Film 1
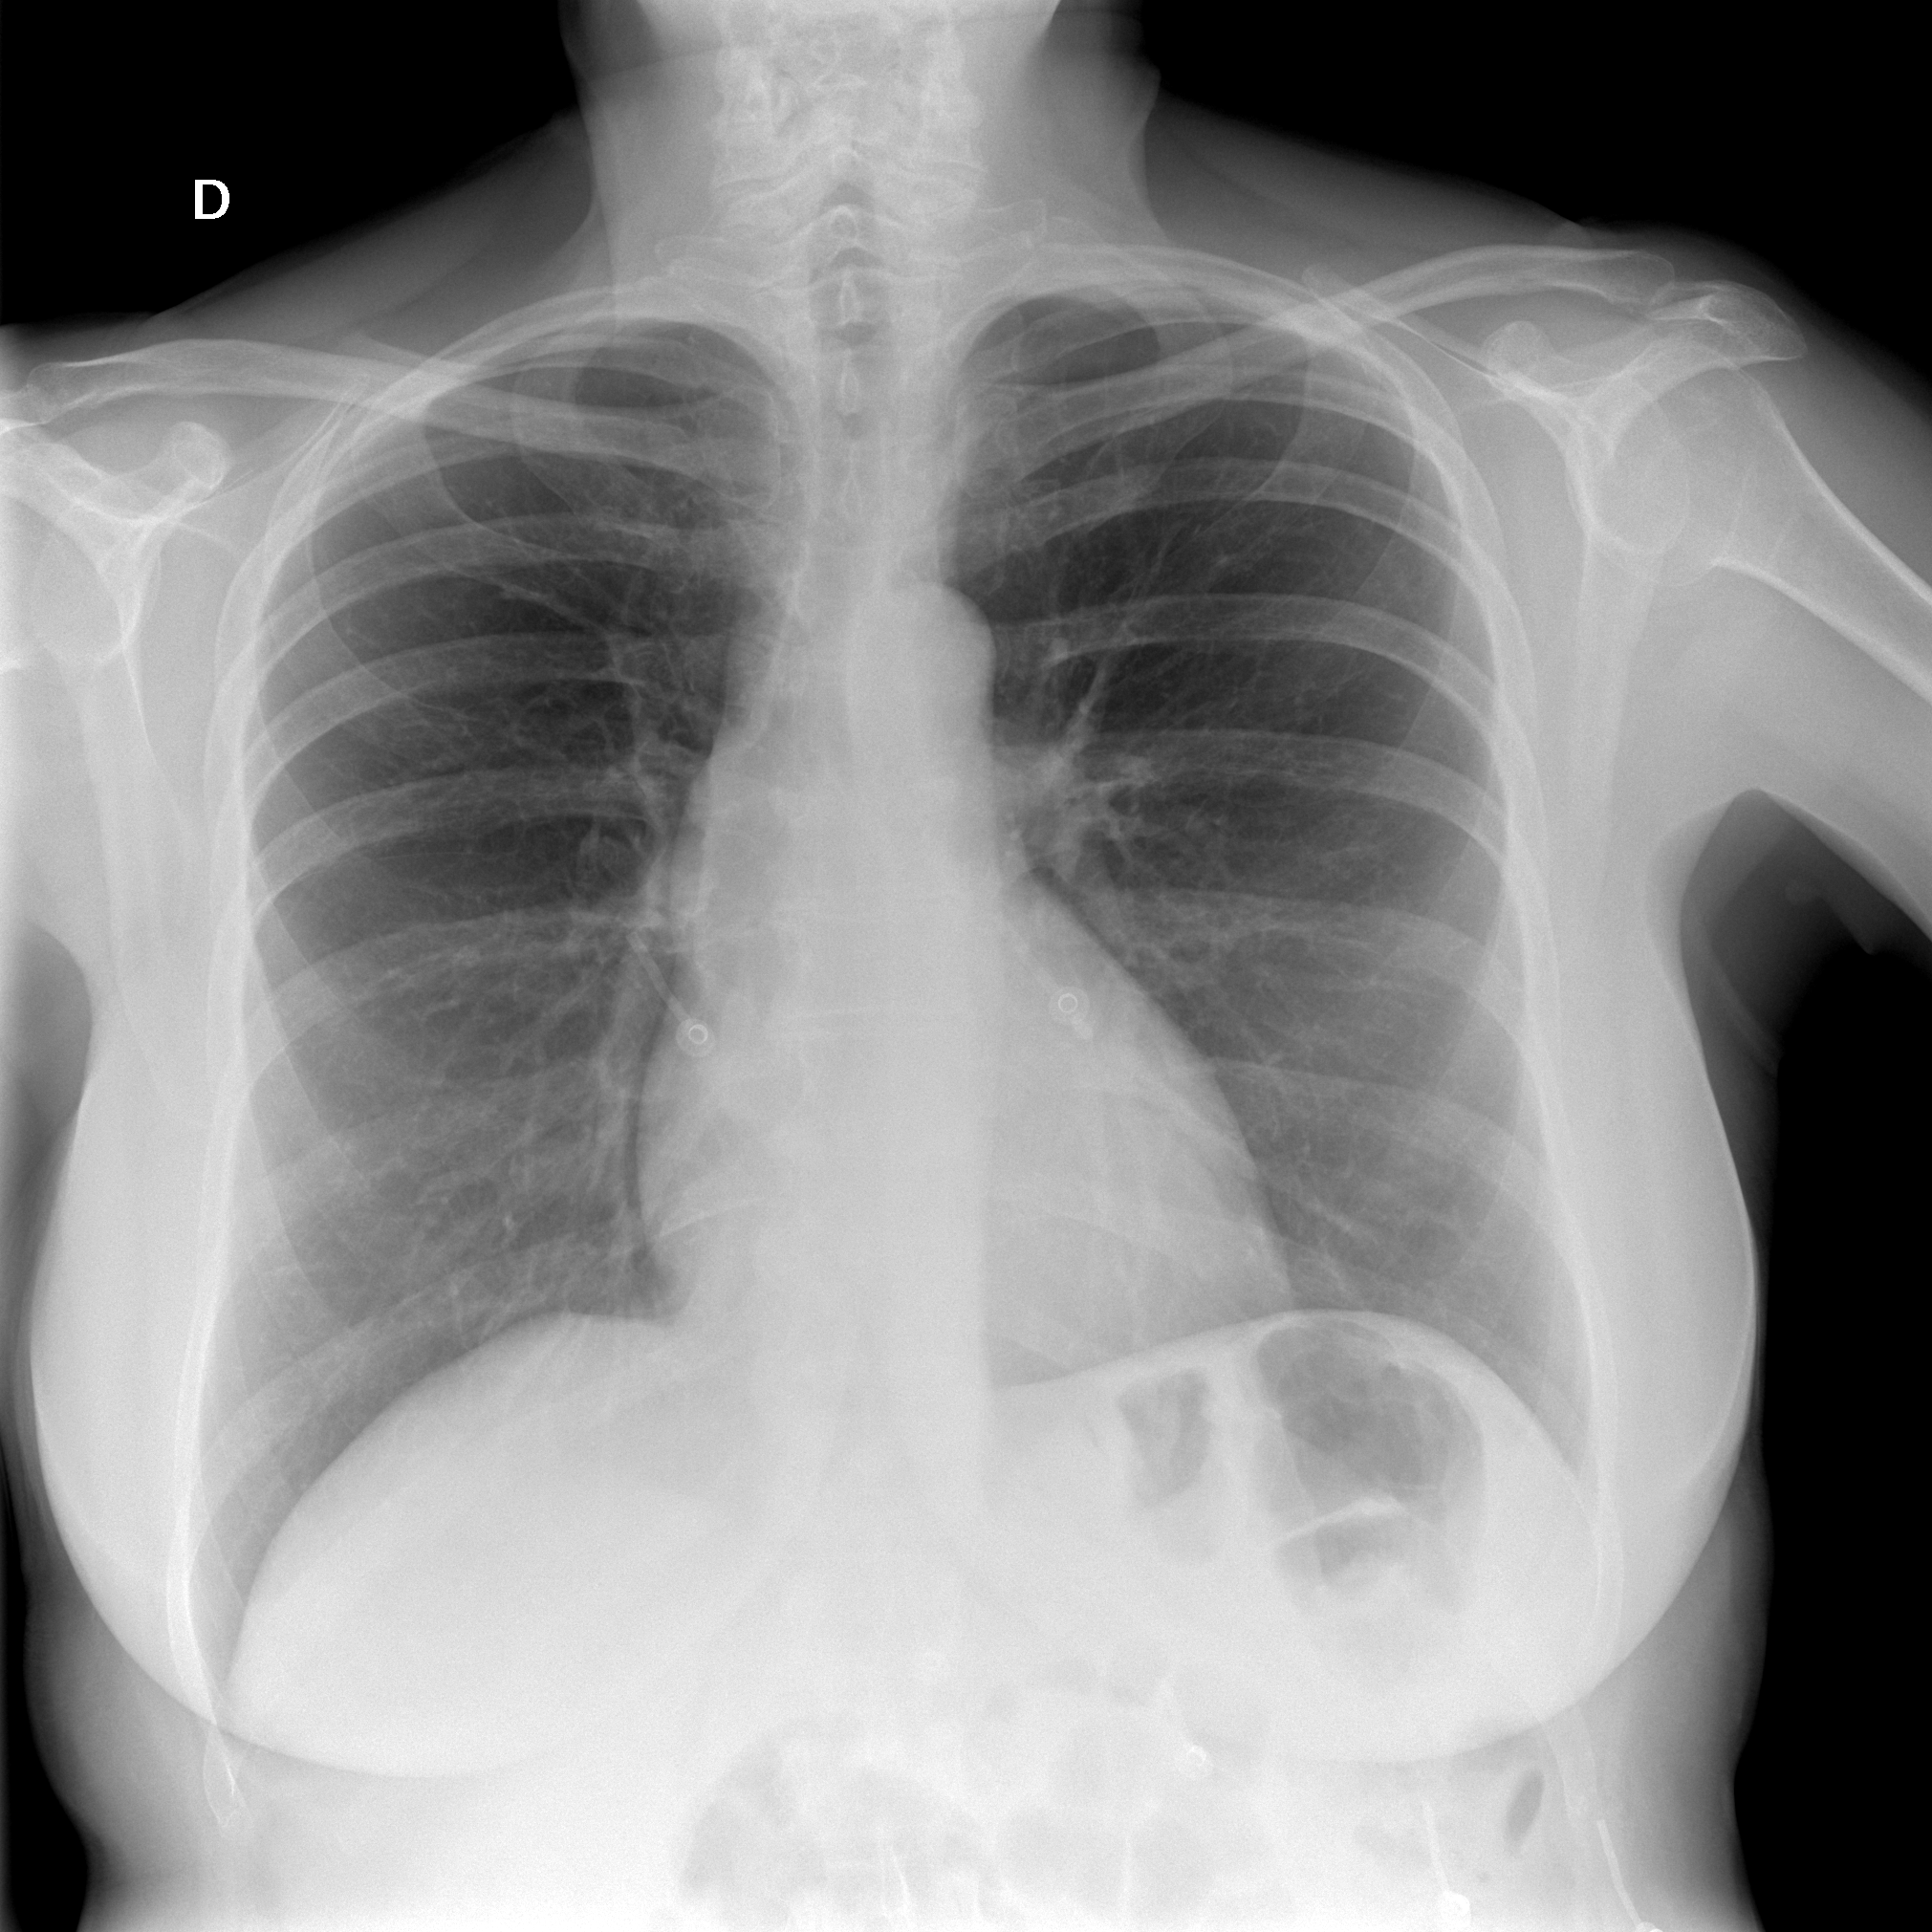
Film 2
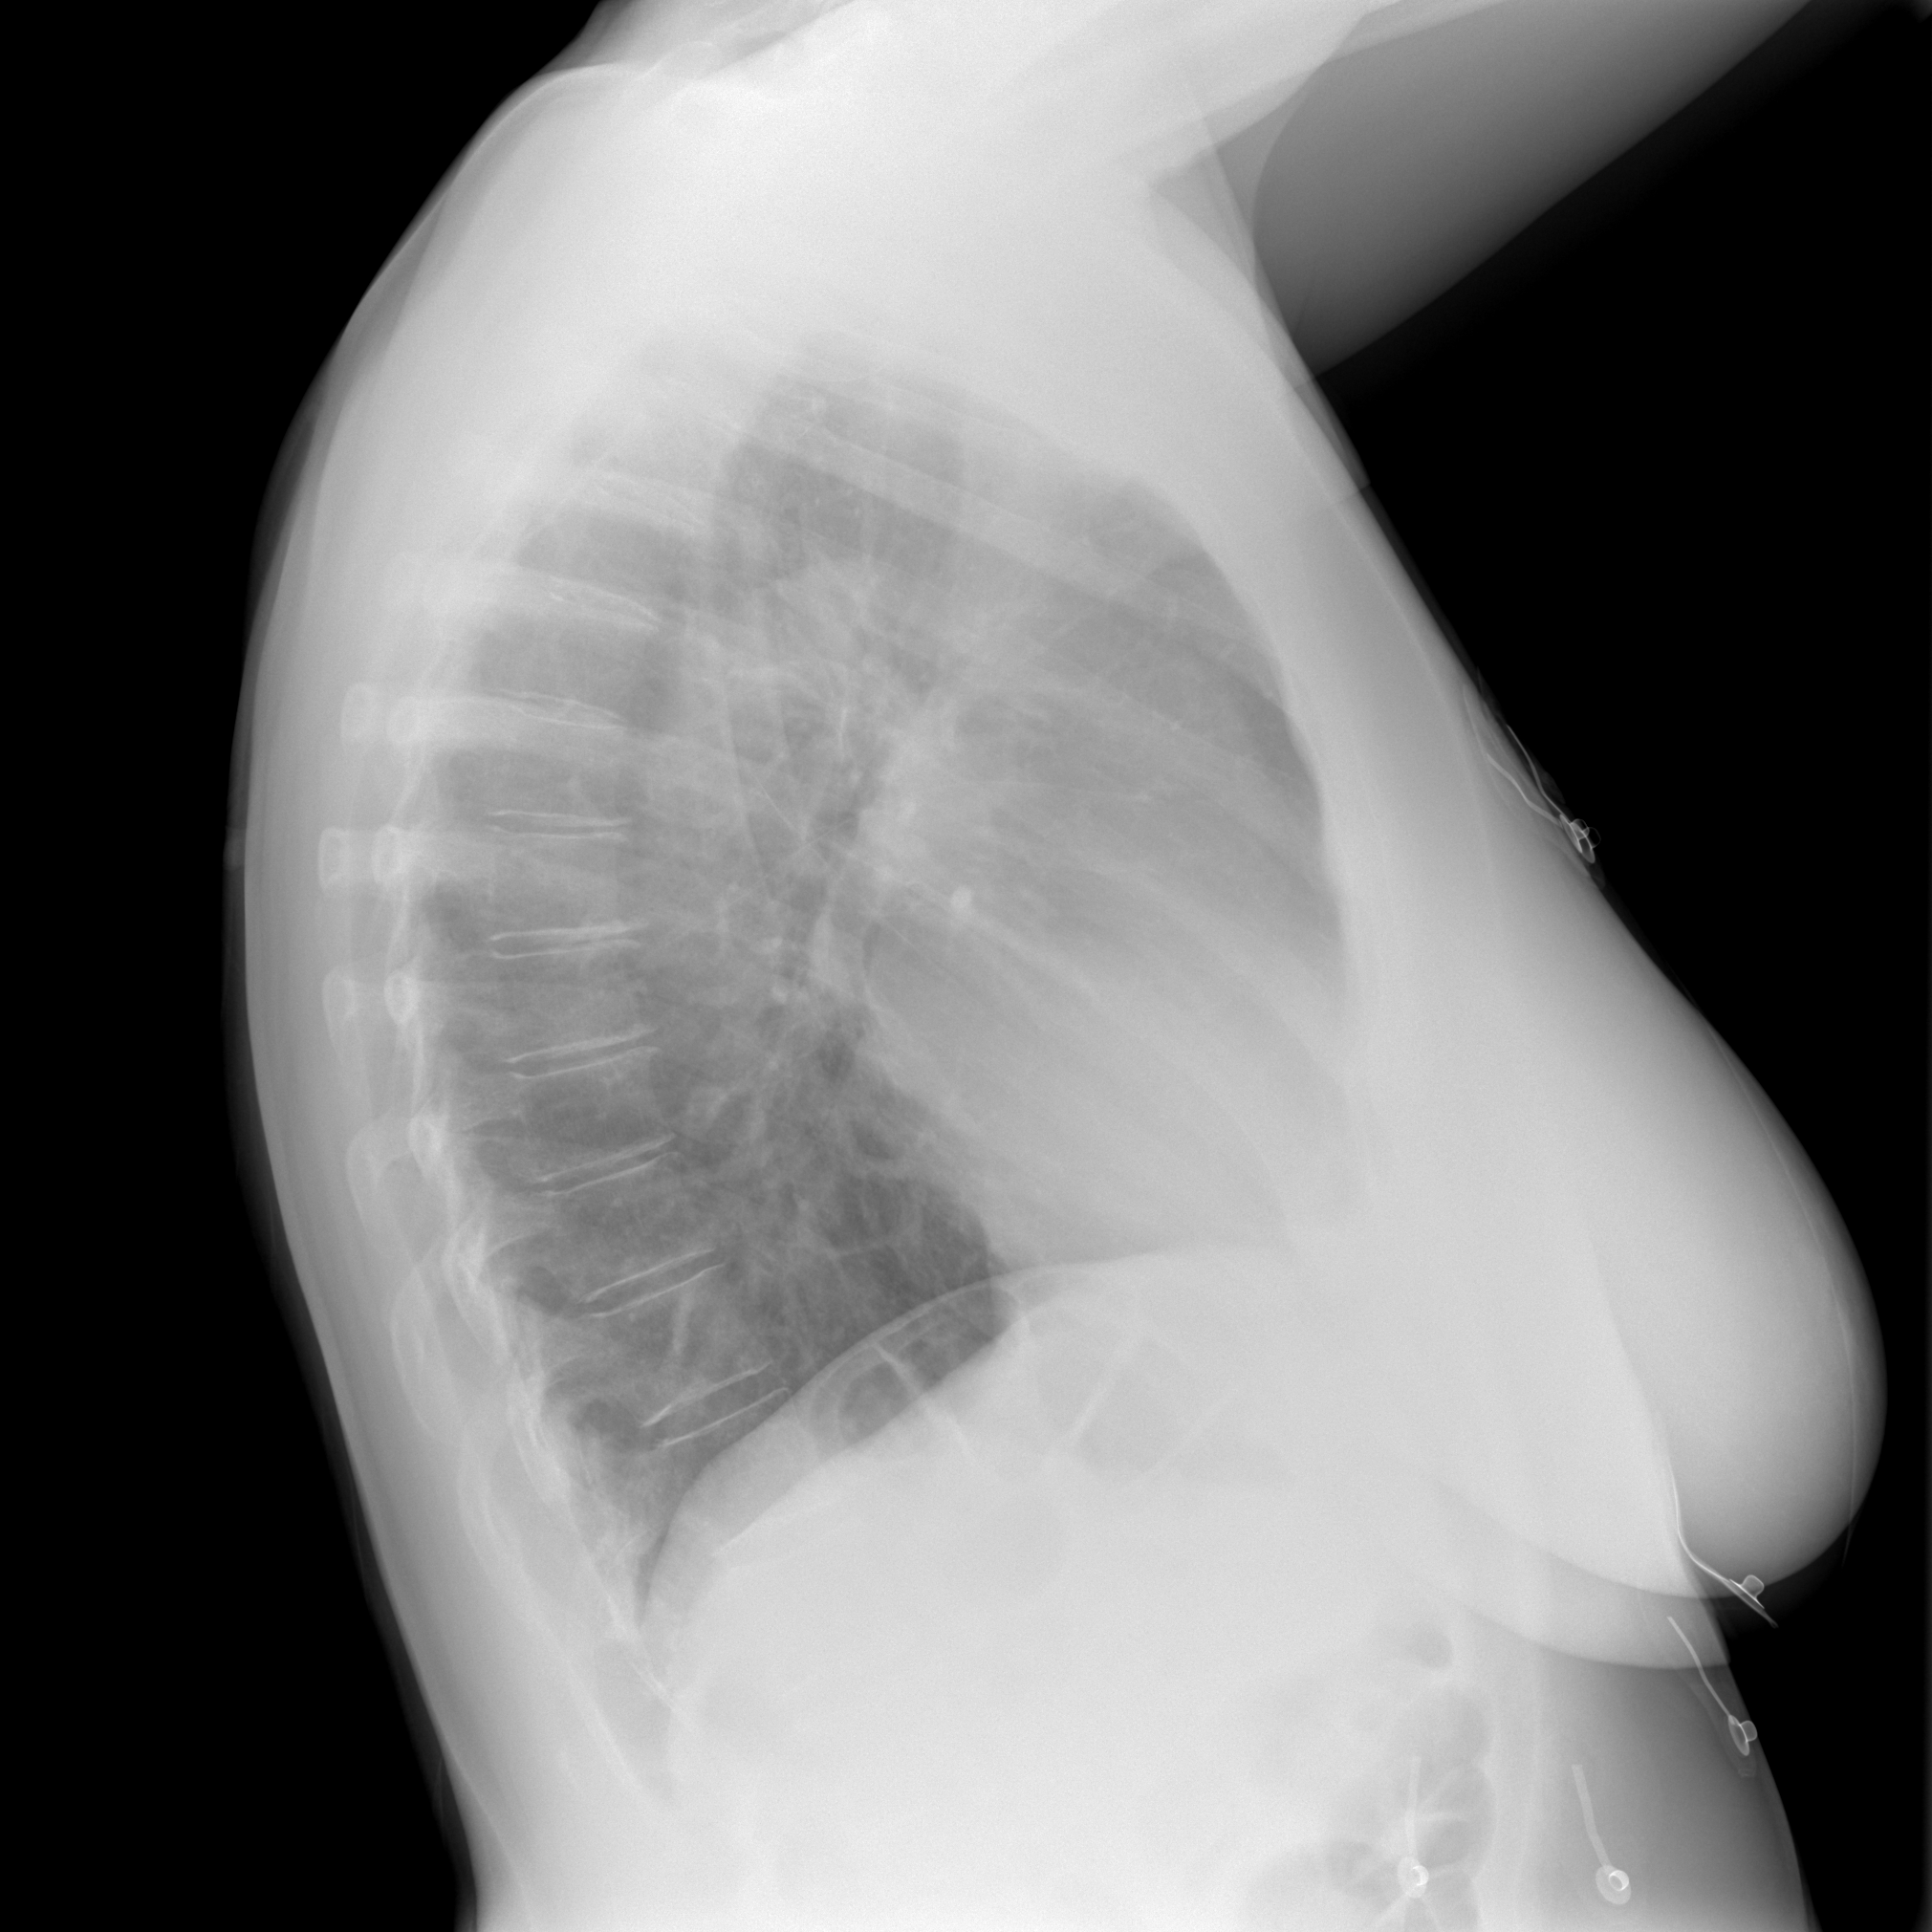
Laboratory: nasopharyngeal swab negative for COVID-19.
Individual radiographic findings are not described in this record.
Two chest films of the same patient: PA (Film 1), lateral (Film 2).
No apparent lung abnormality was recorded.